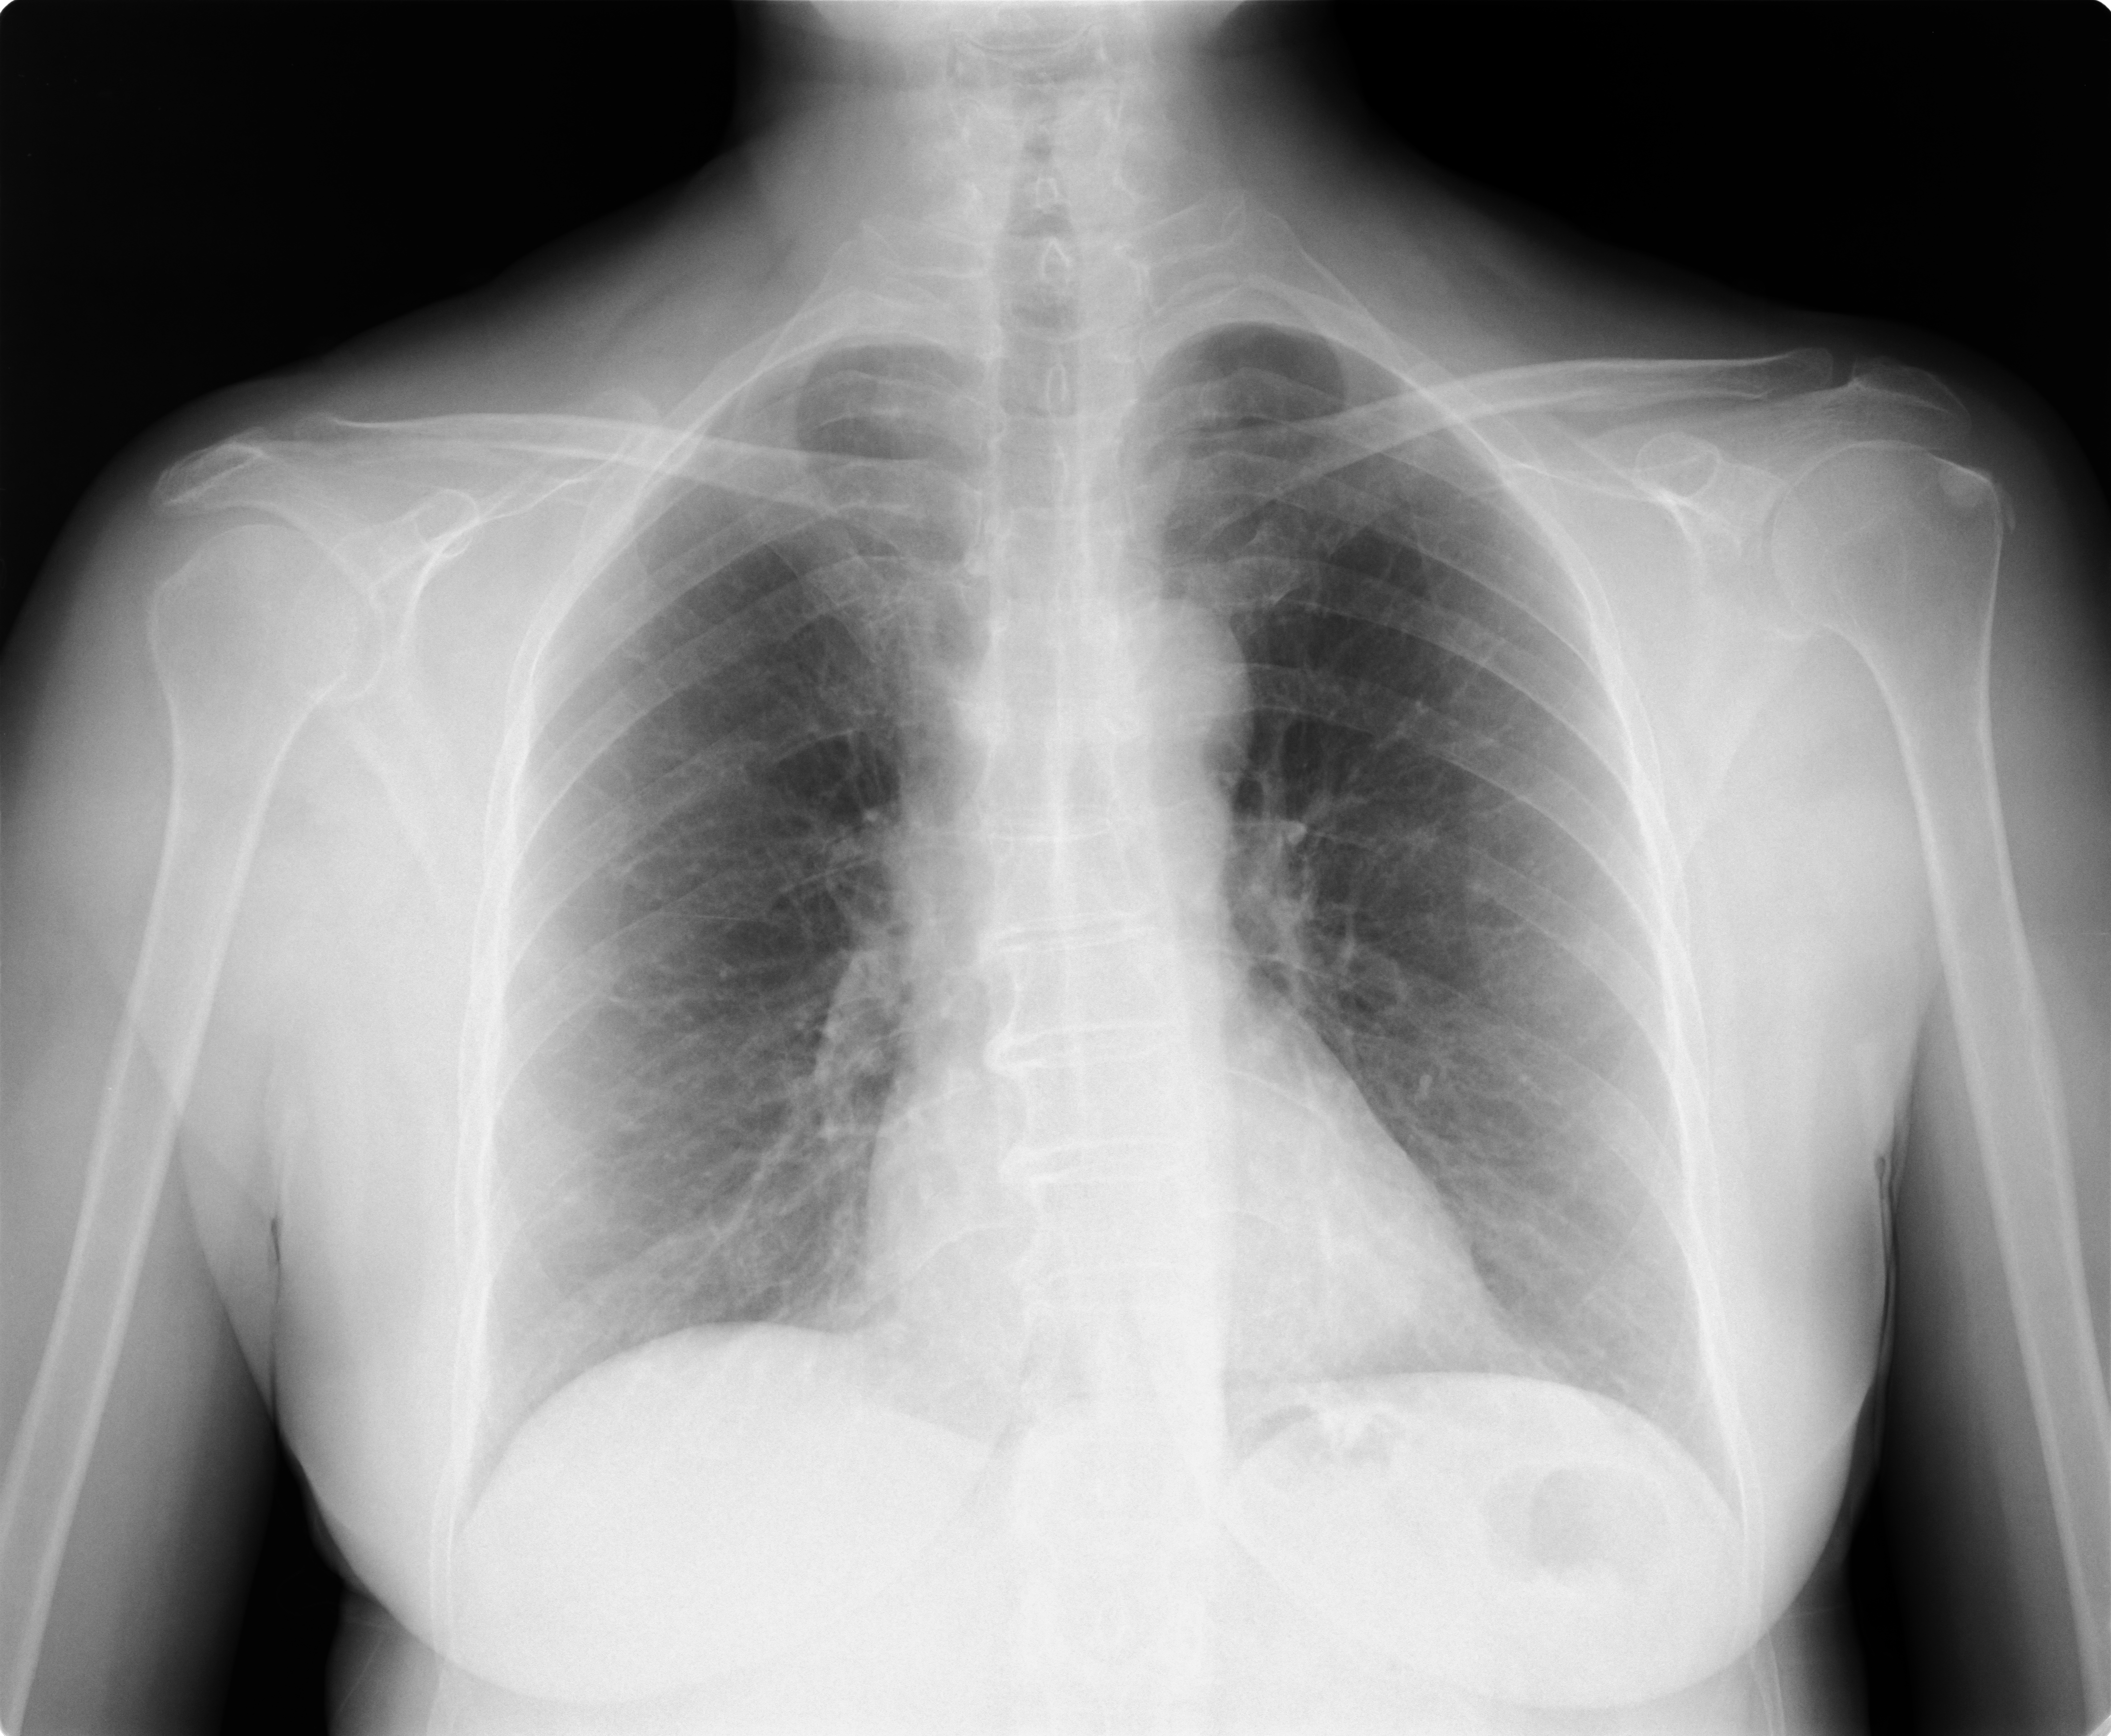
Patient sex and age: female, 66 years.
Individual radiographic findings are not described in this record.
This is a radiograph of the chest.
SARS-CoV-2 swab:
Positive.
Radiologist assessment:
No apparent lung abnormality.